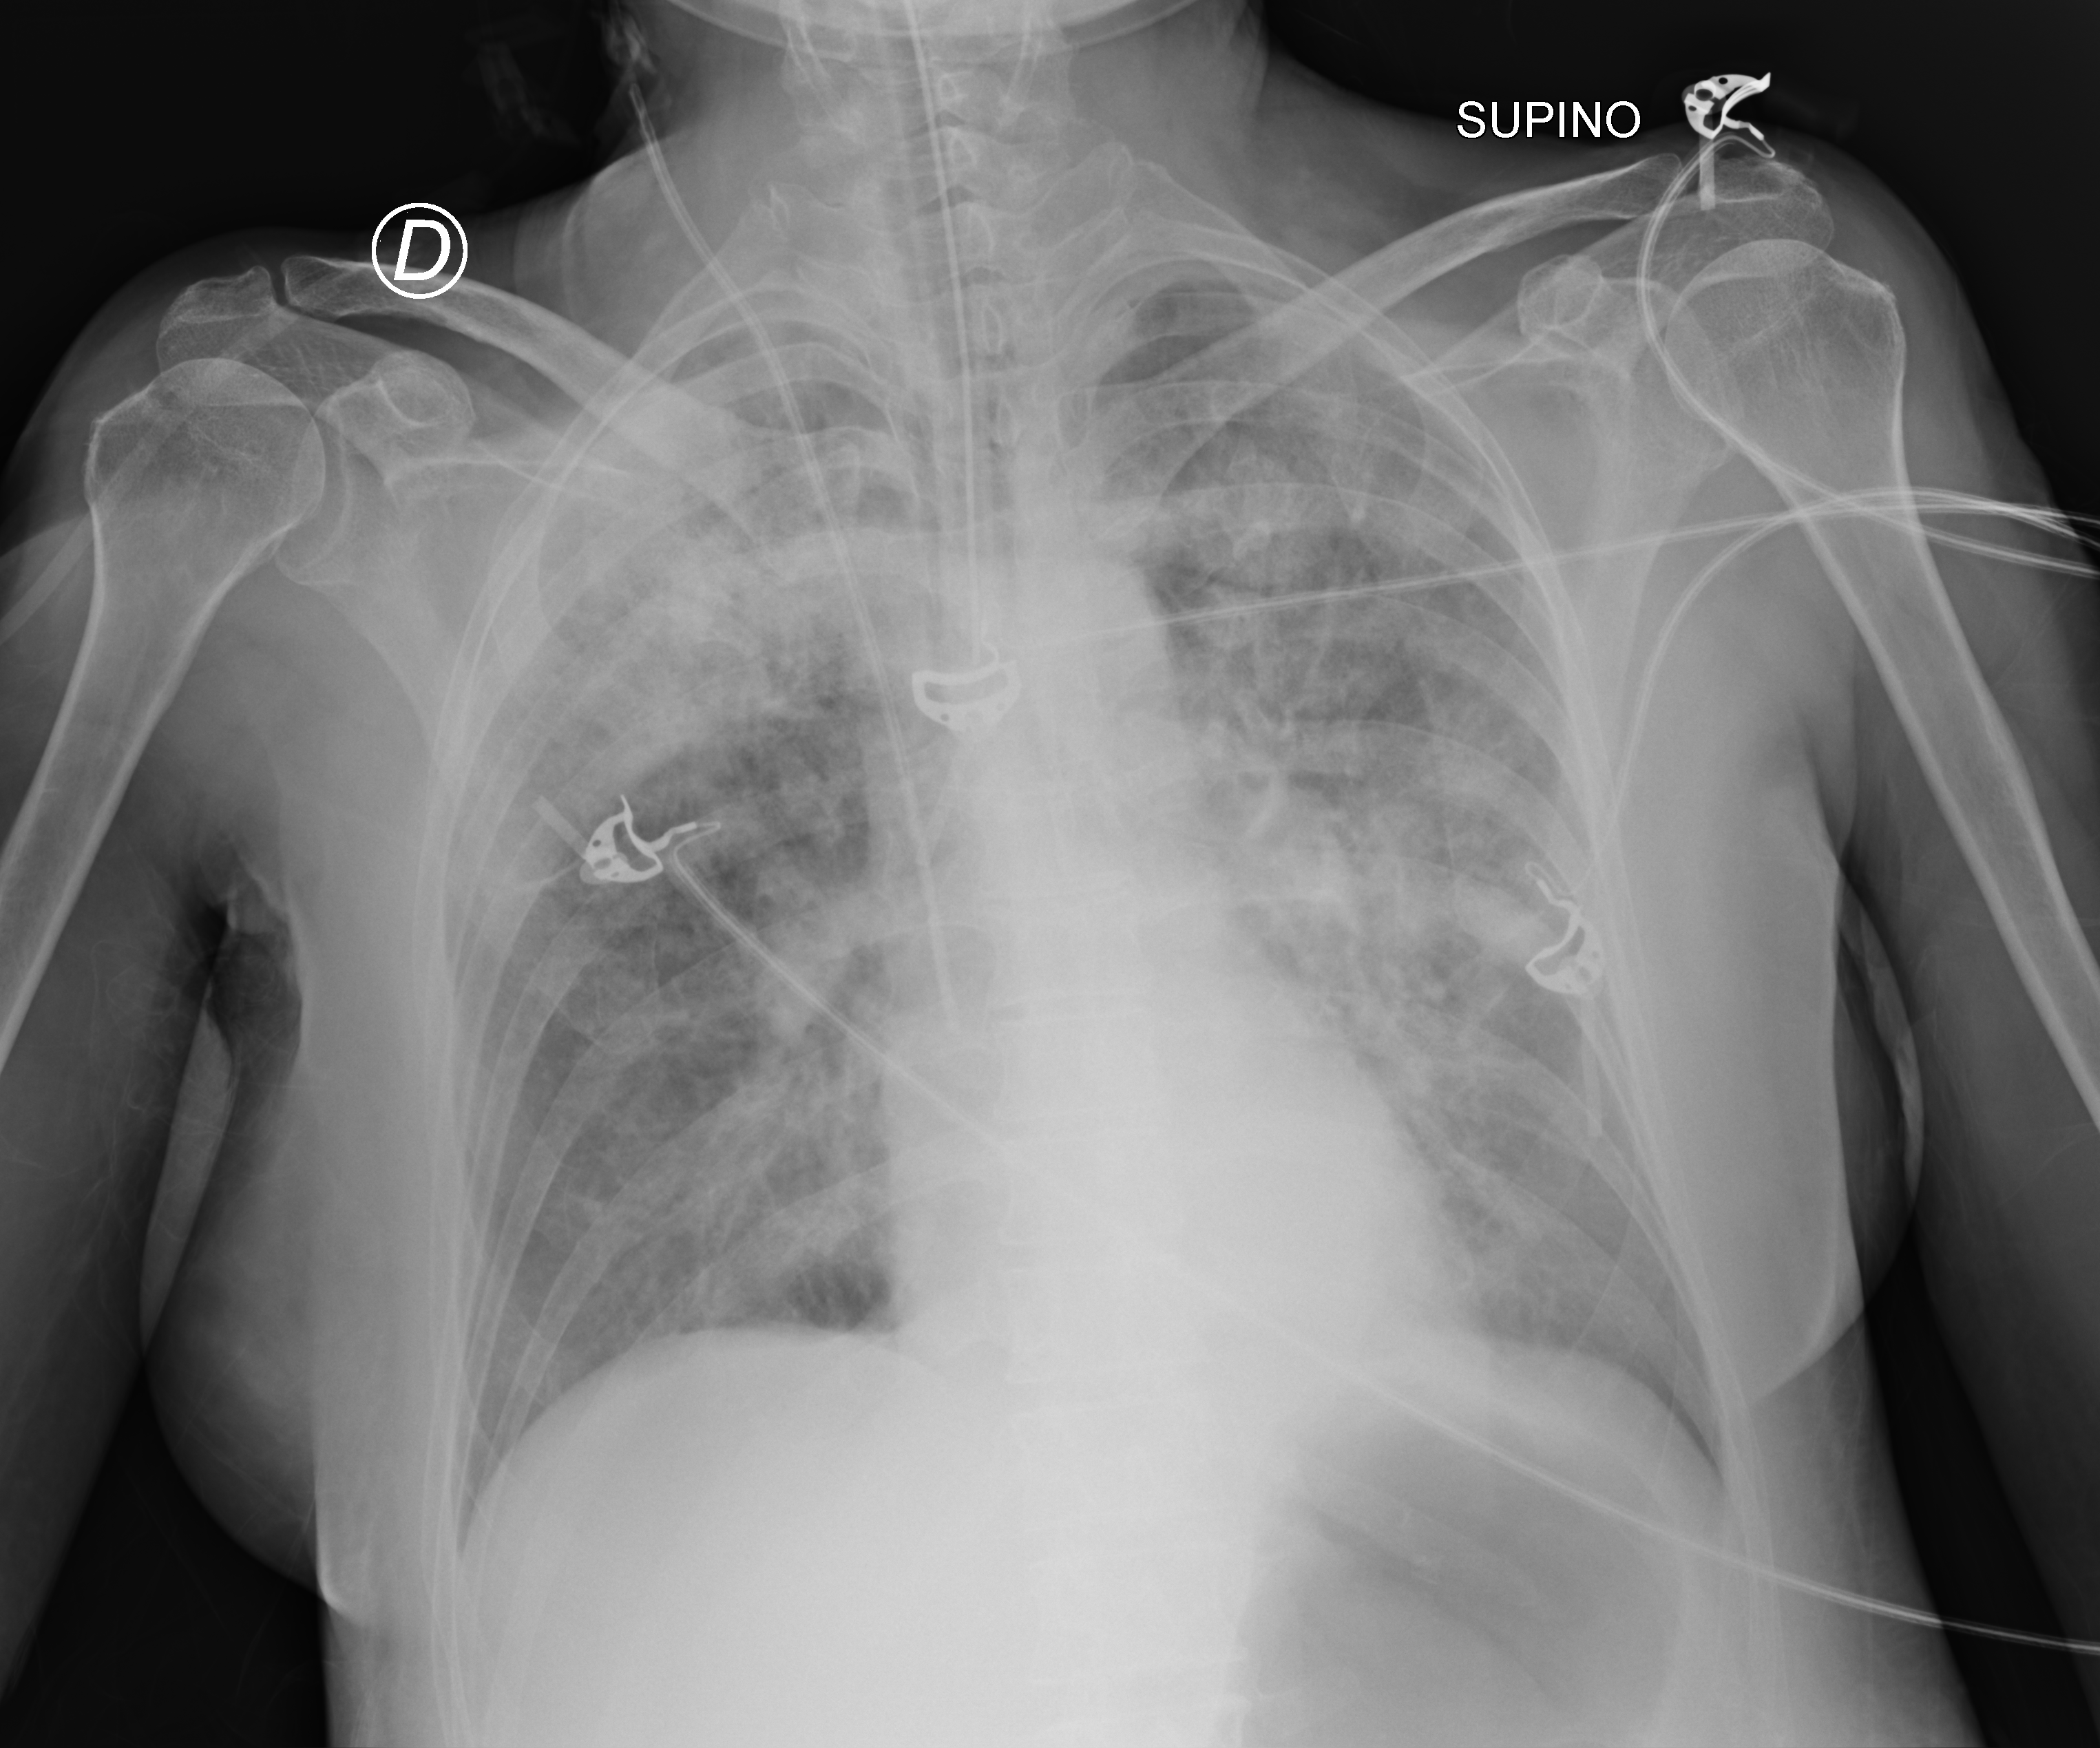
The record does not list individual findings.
Study: chest X-ray
View: anteroposterior (AP)
SARS-CoV-2 swab result: negative
Finding label: abnormal (finding recorded)